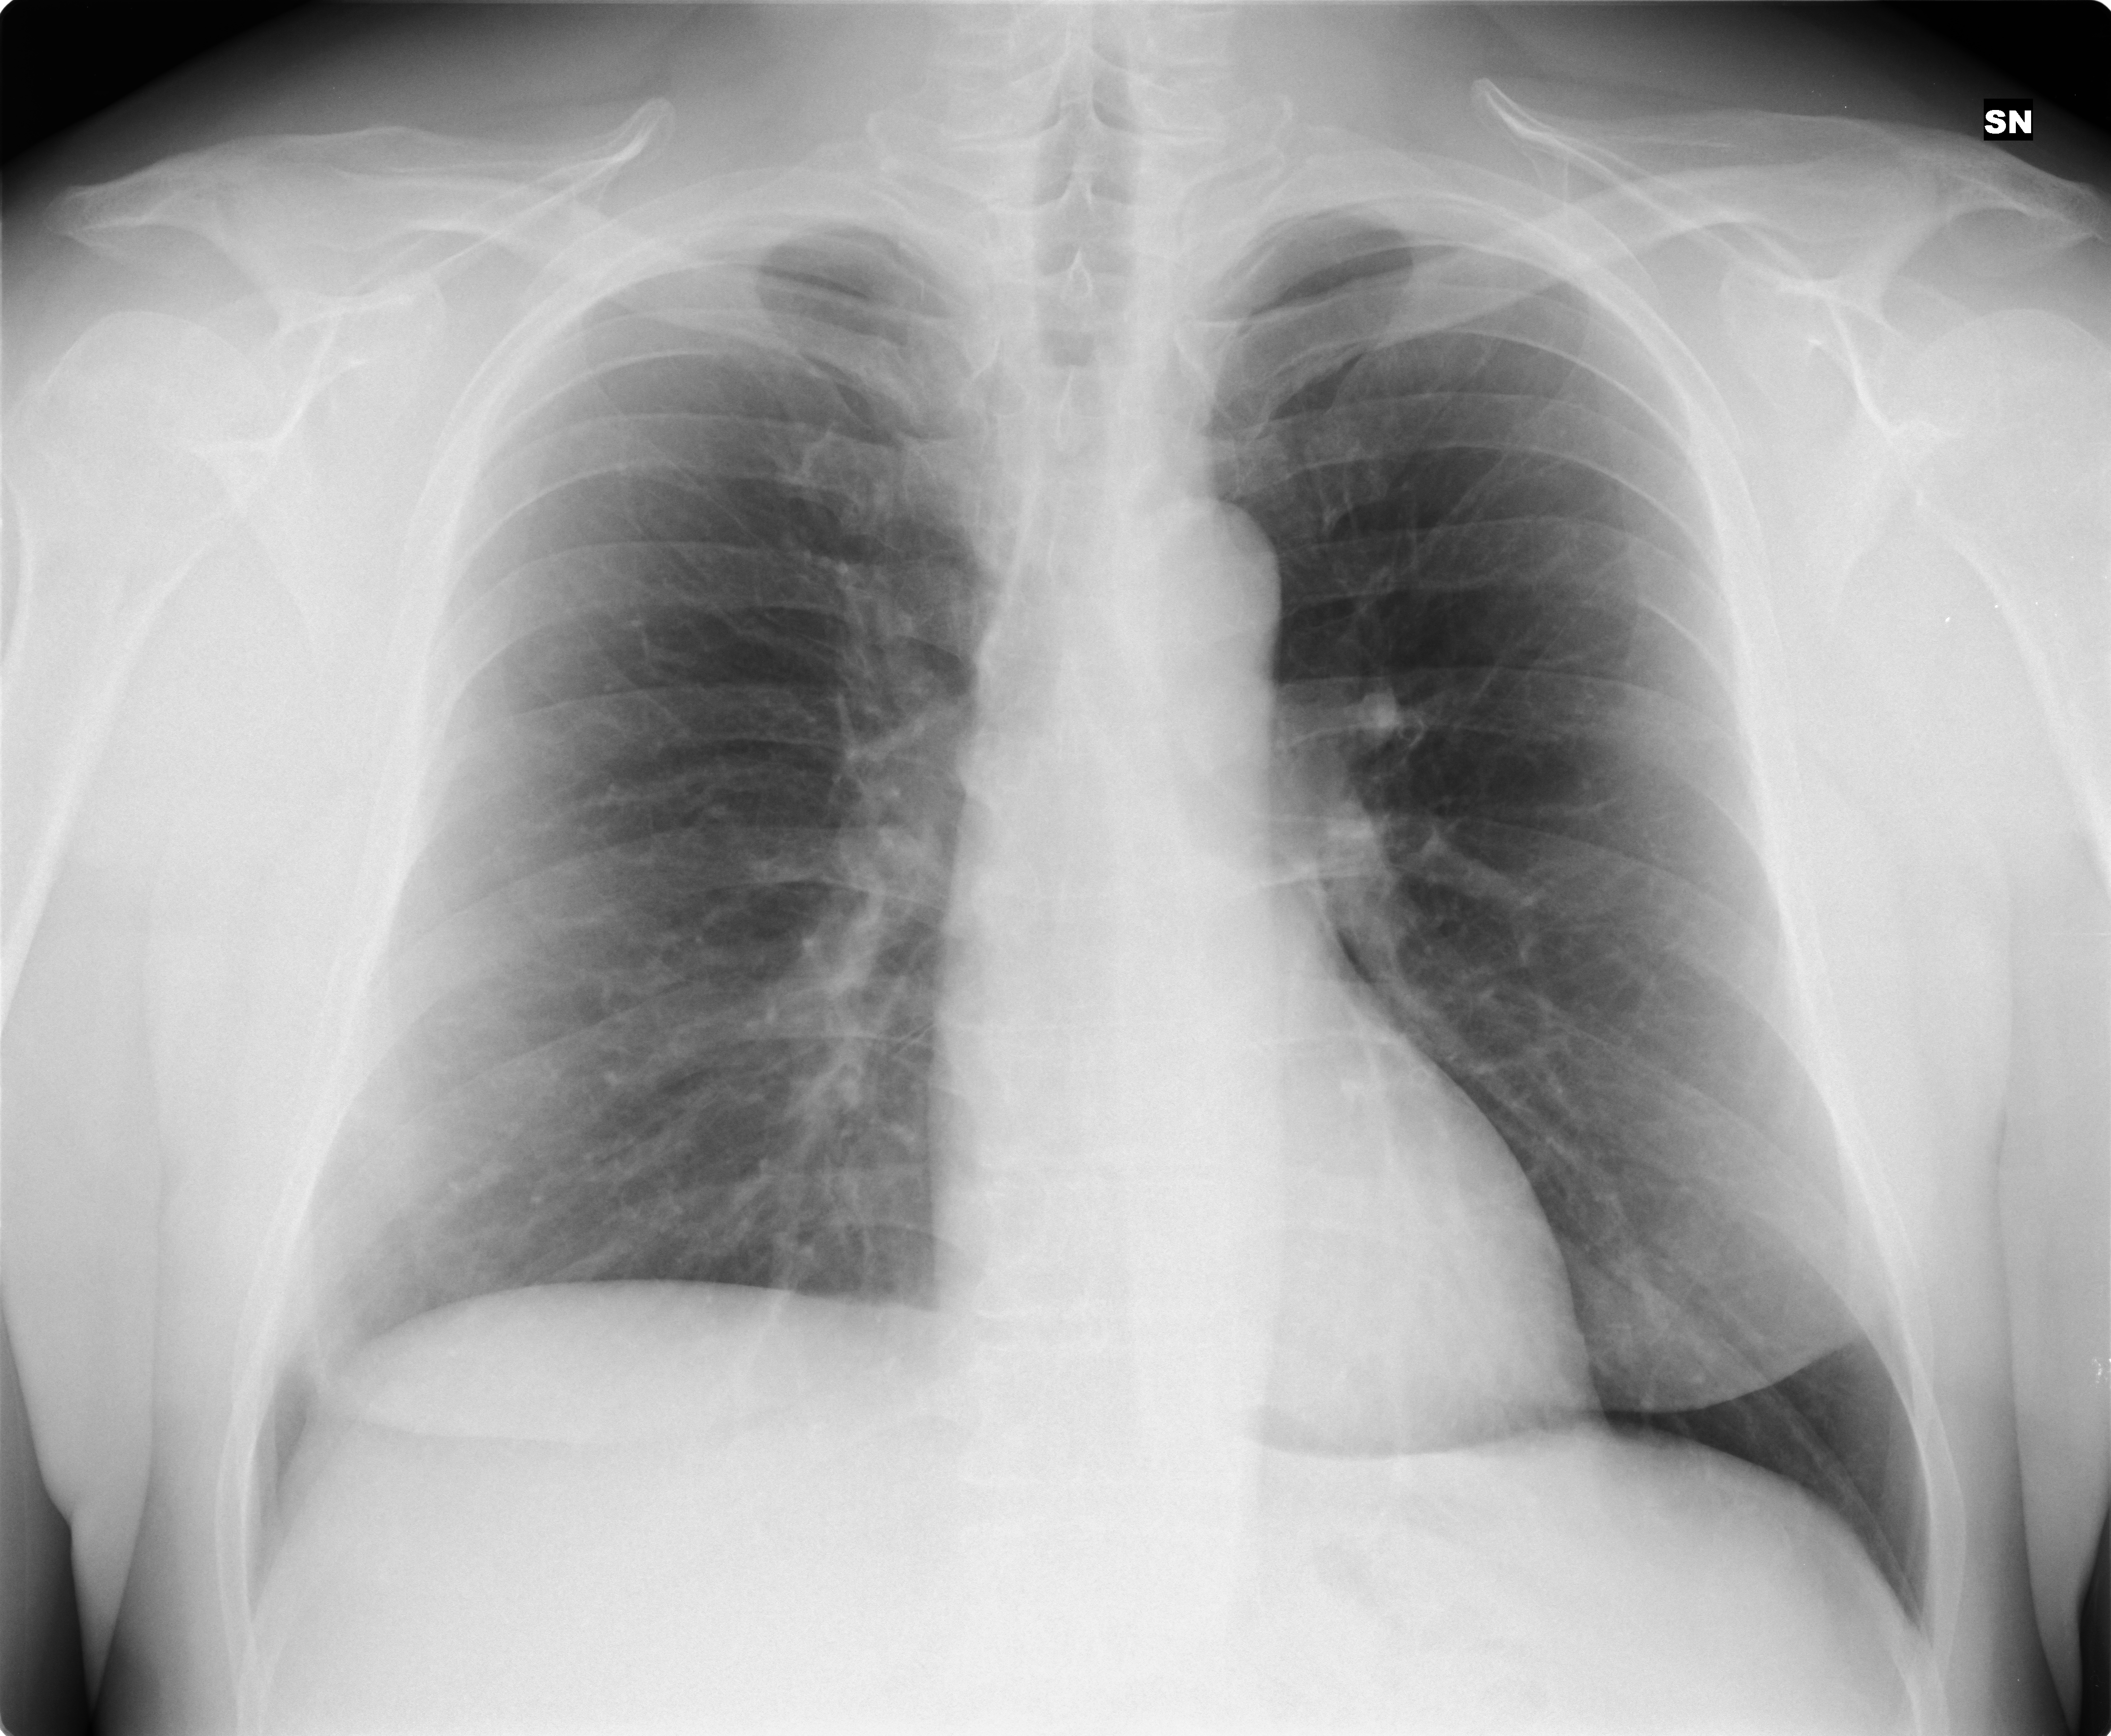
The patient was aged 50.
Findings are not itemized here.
{
  "study": "CXR",
  "patient_sex": "male",
  "sars_cov_2_swab": "positive (virus detected)",
  "radiologist_label": "no apparent lung abnormality"
}